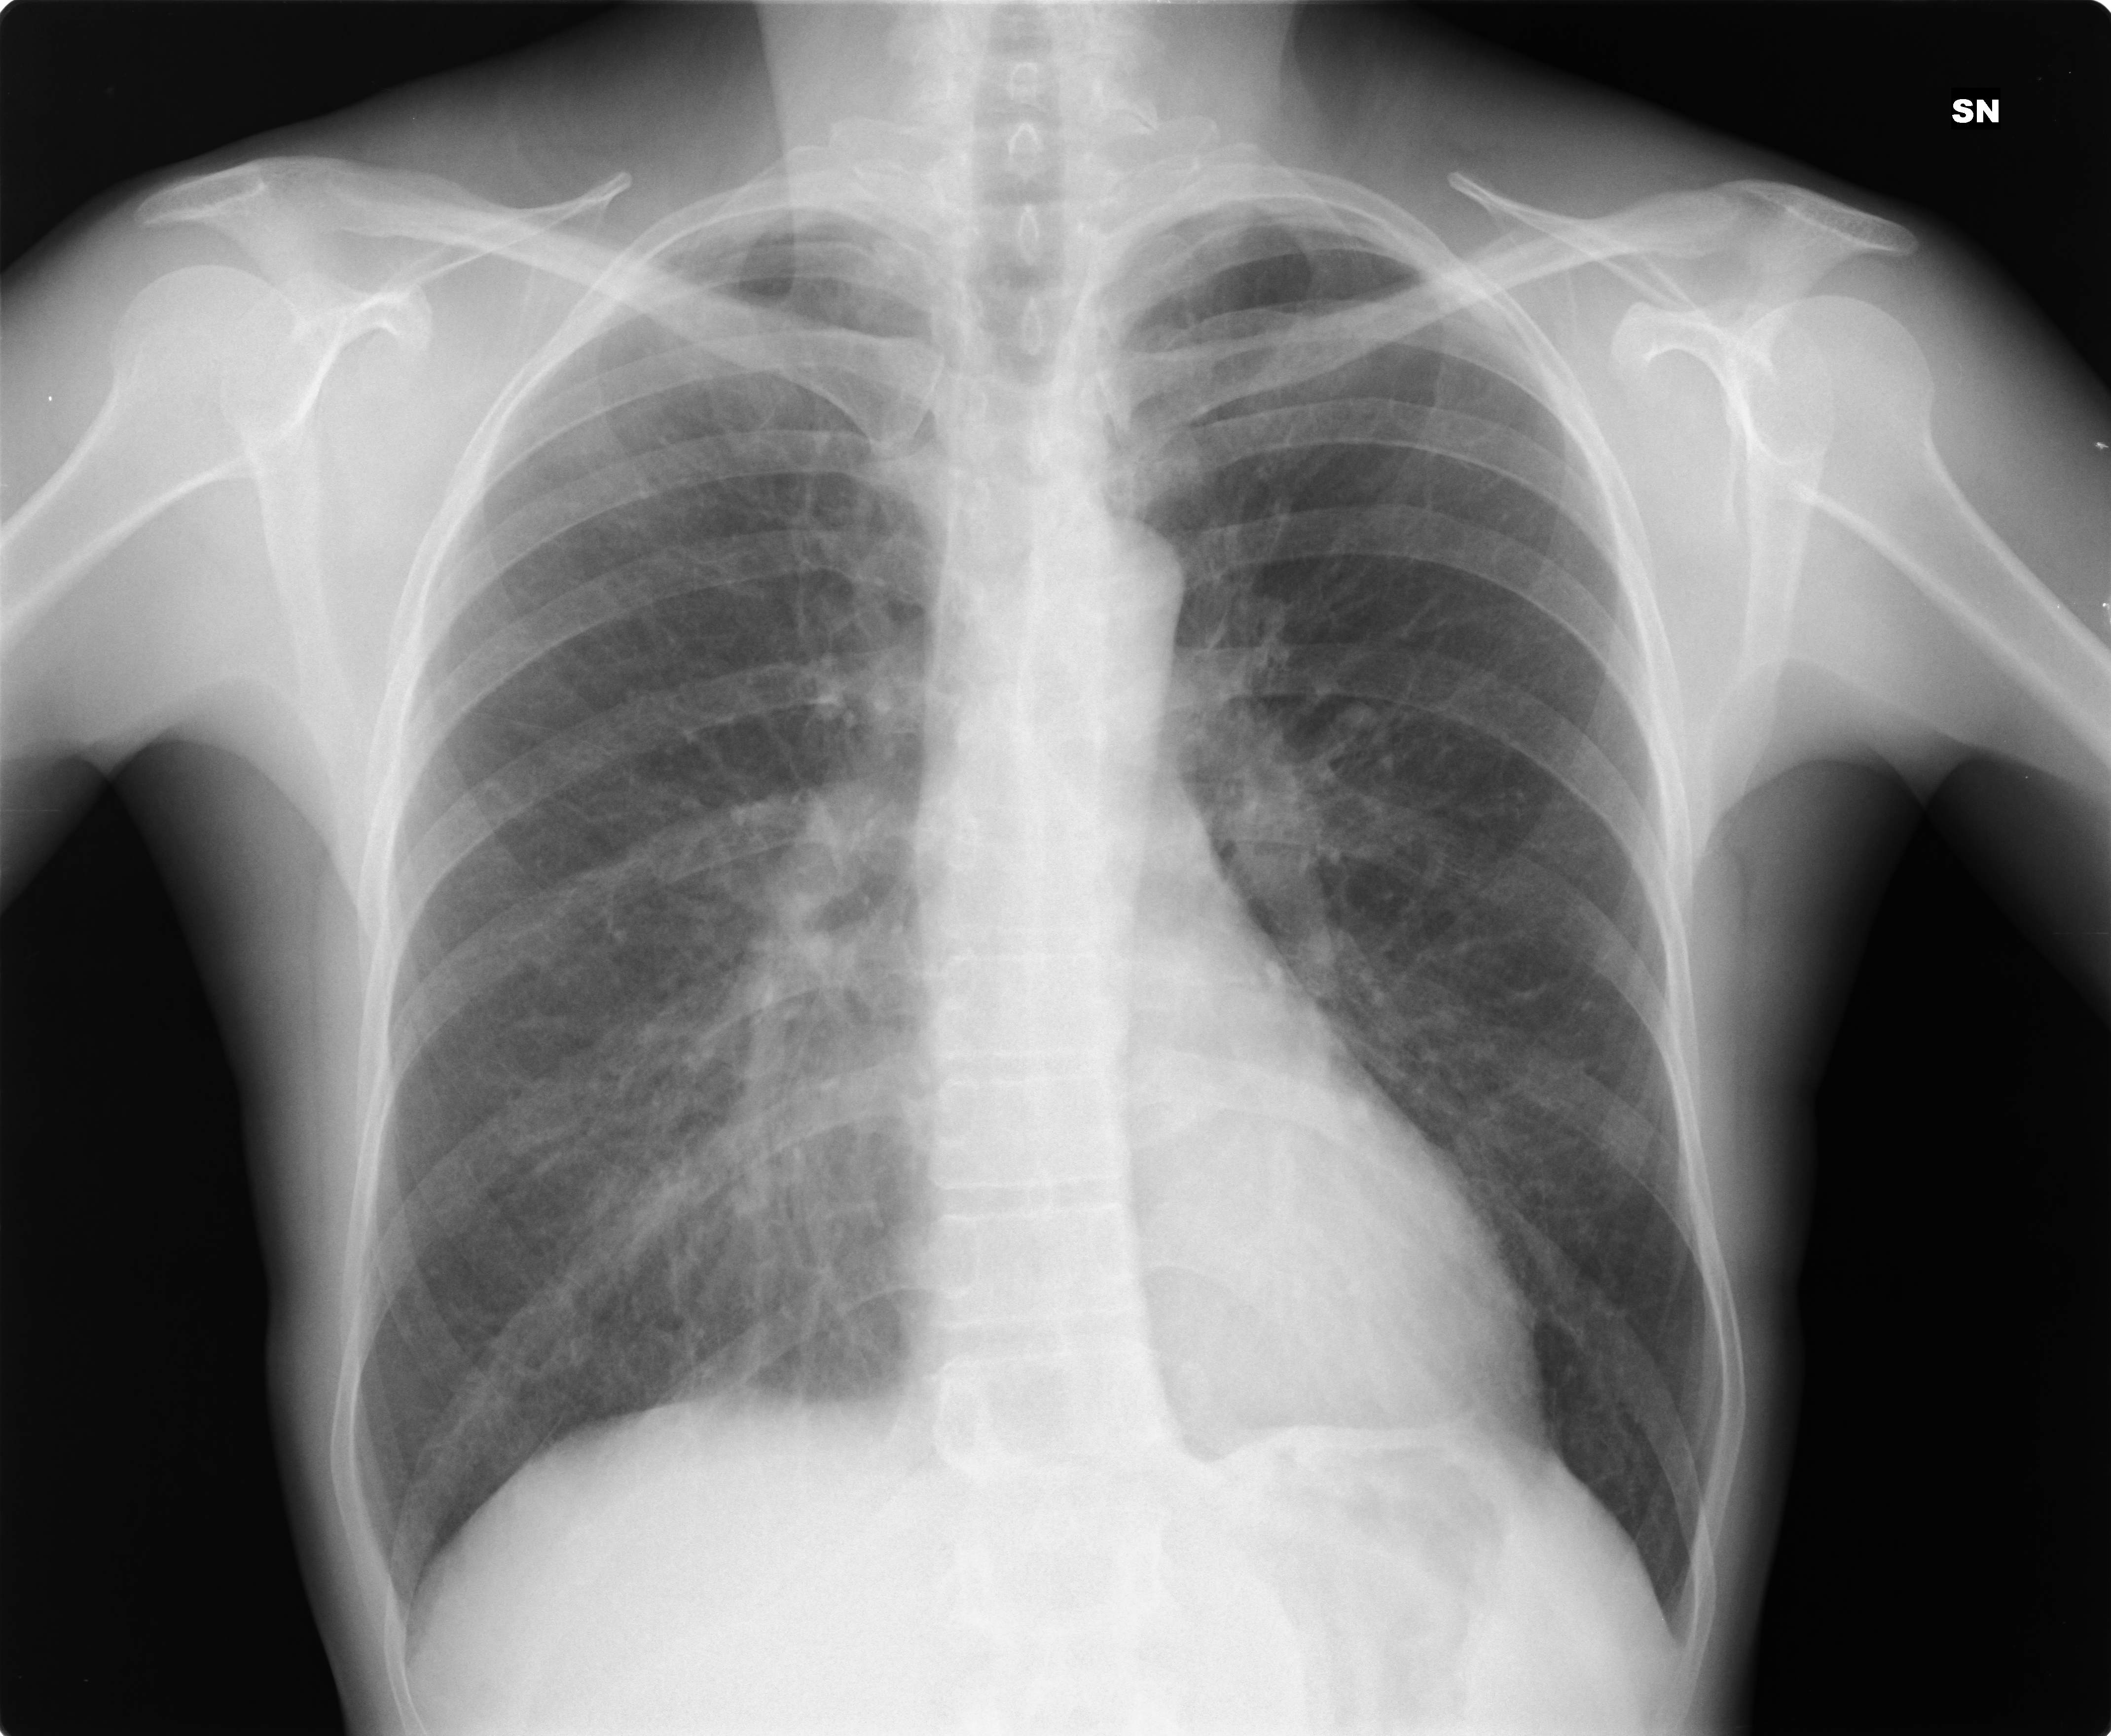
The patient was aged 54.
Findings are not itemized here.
Examination: chest X-ray
Sex: female
COVID-19 swab: negative
Radiologist review: abnormal finding present